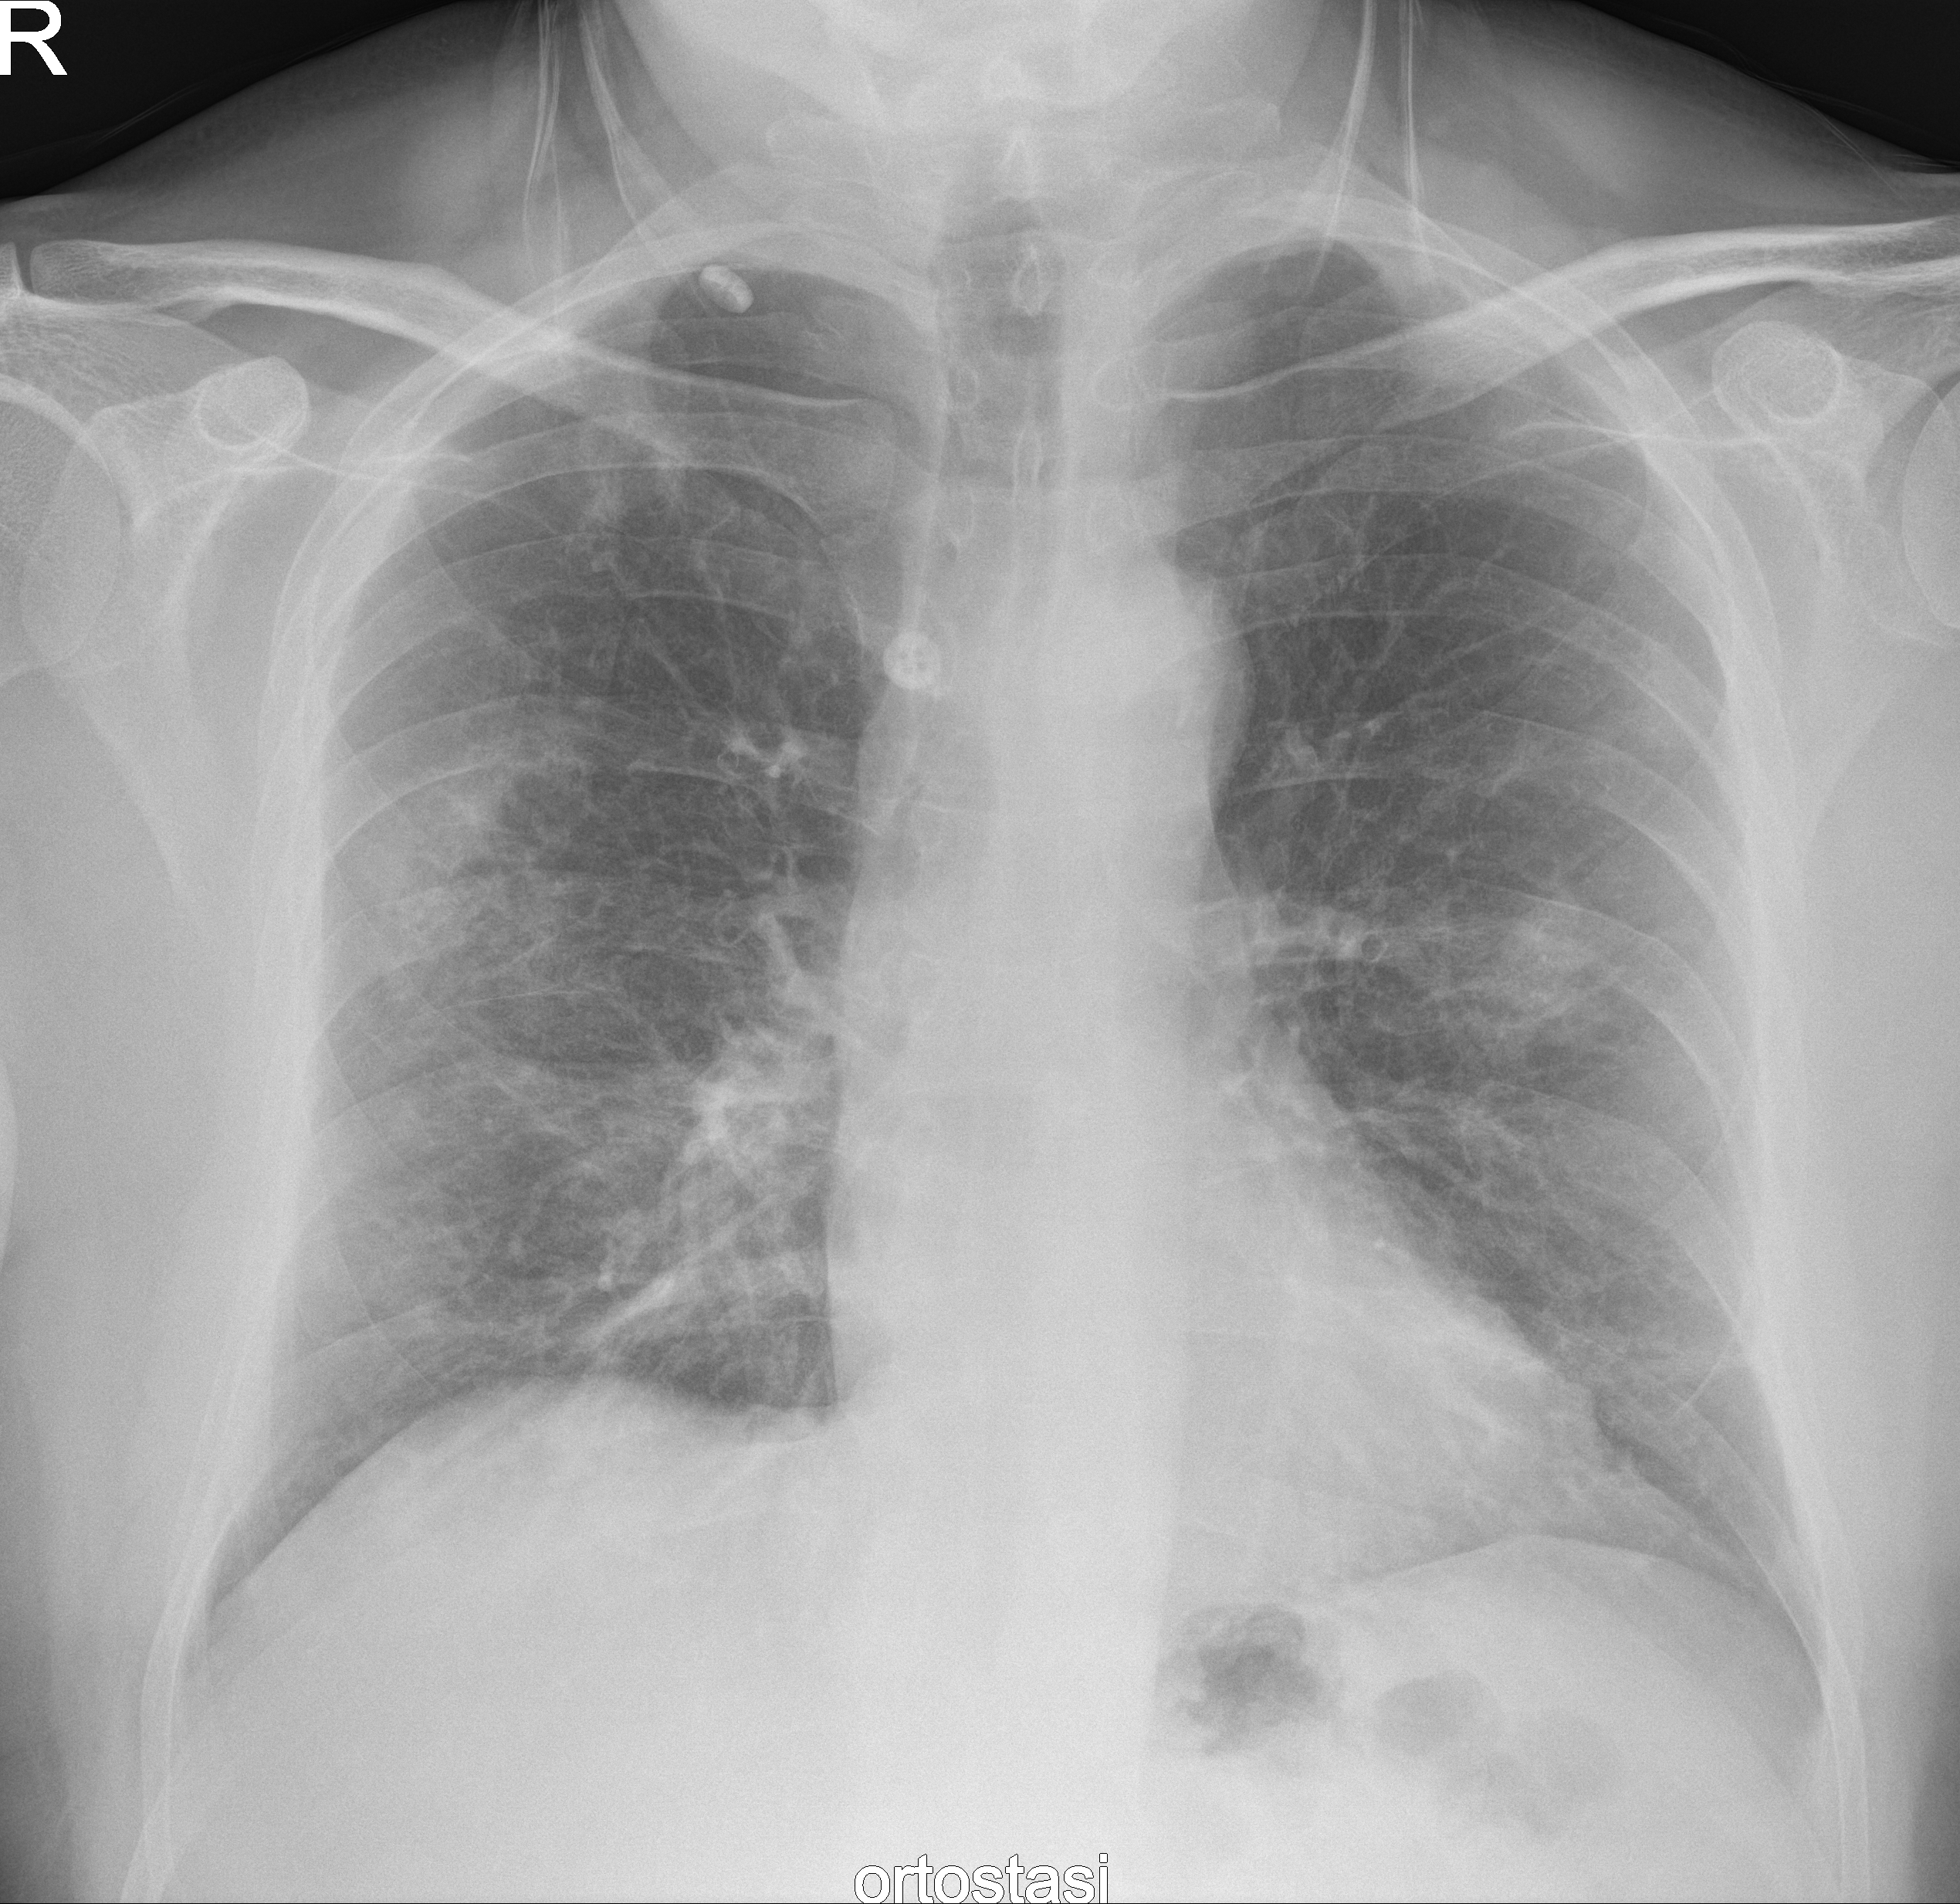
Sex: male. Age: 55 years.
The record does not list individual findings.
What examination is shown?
Examination: chest radiograph, single posteroanterior (PA) view.
Laboratory testing of a nasopharyngeal swab was positive for SARS-CoV-2.